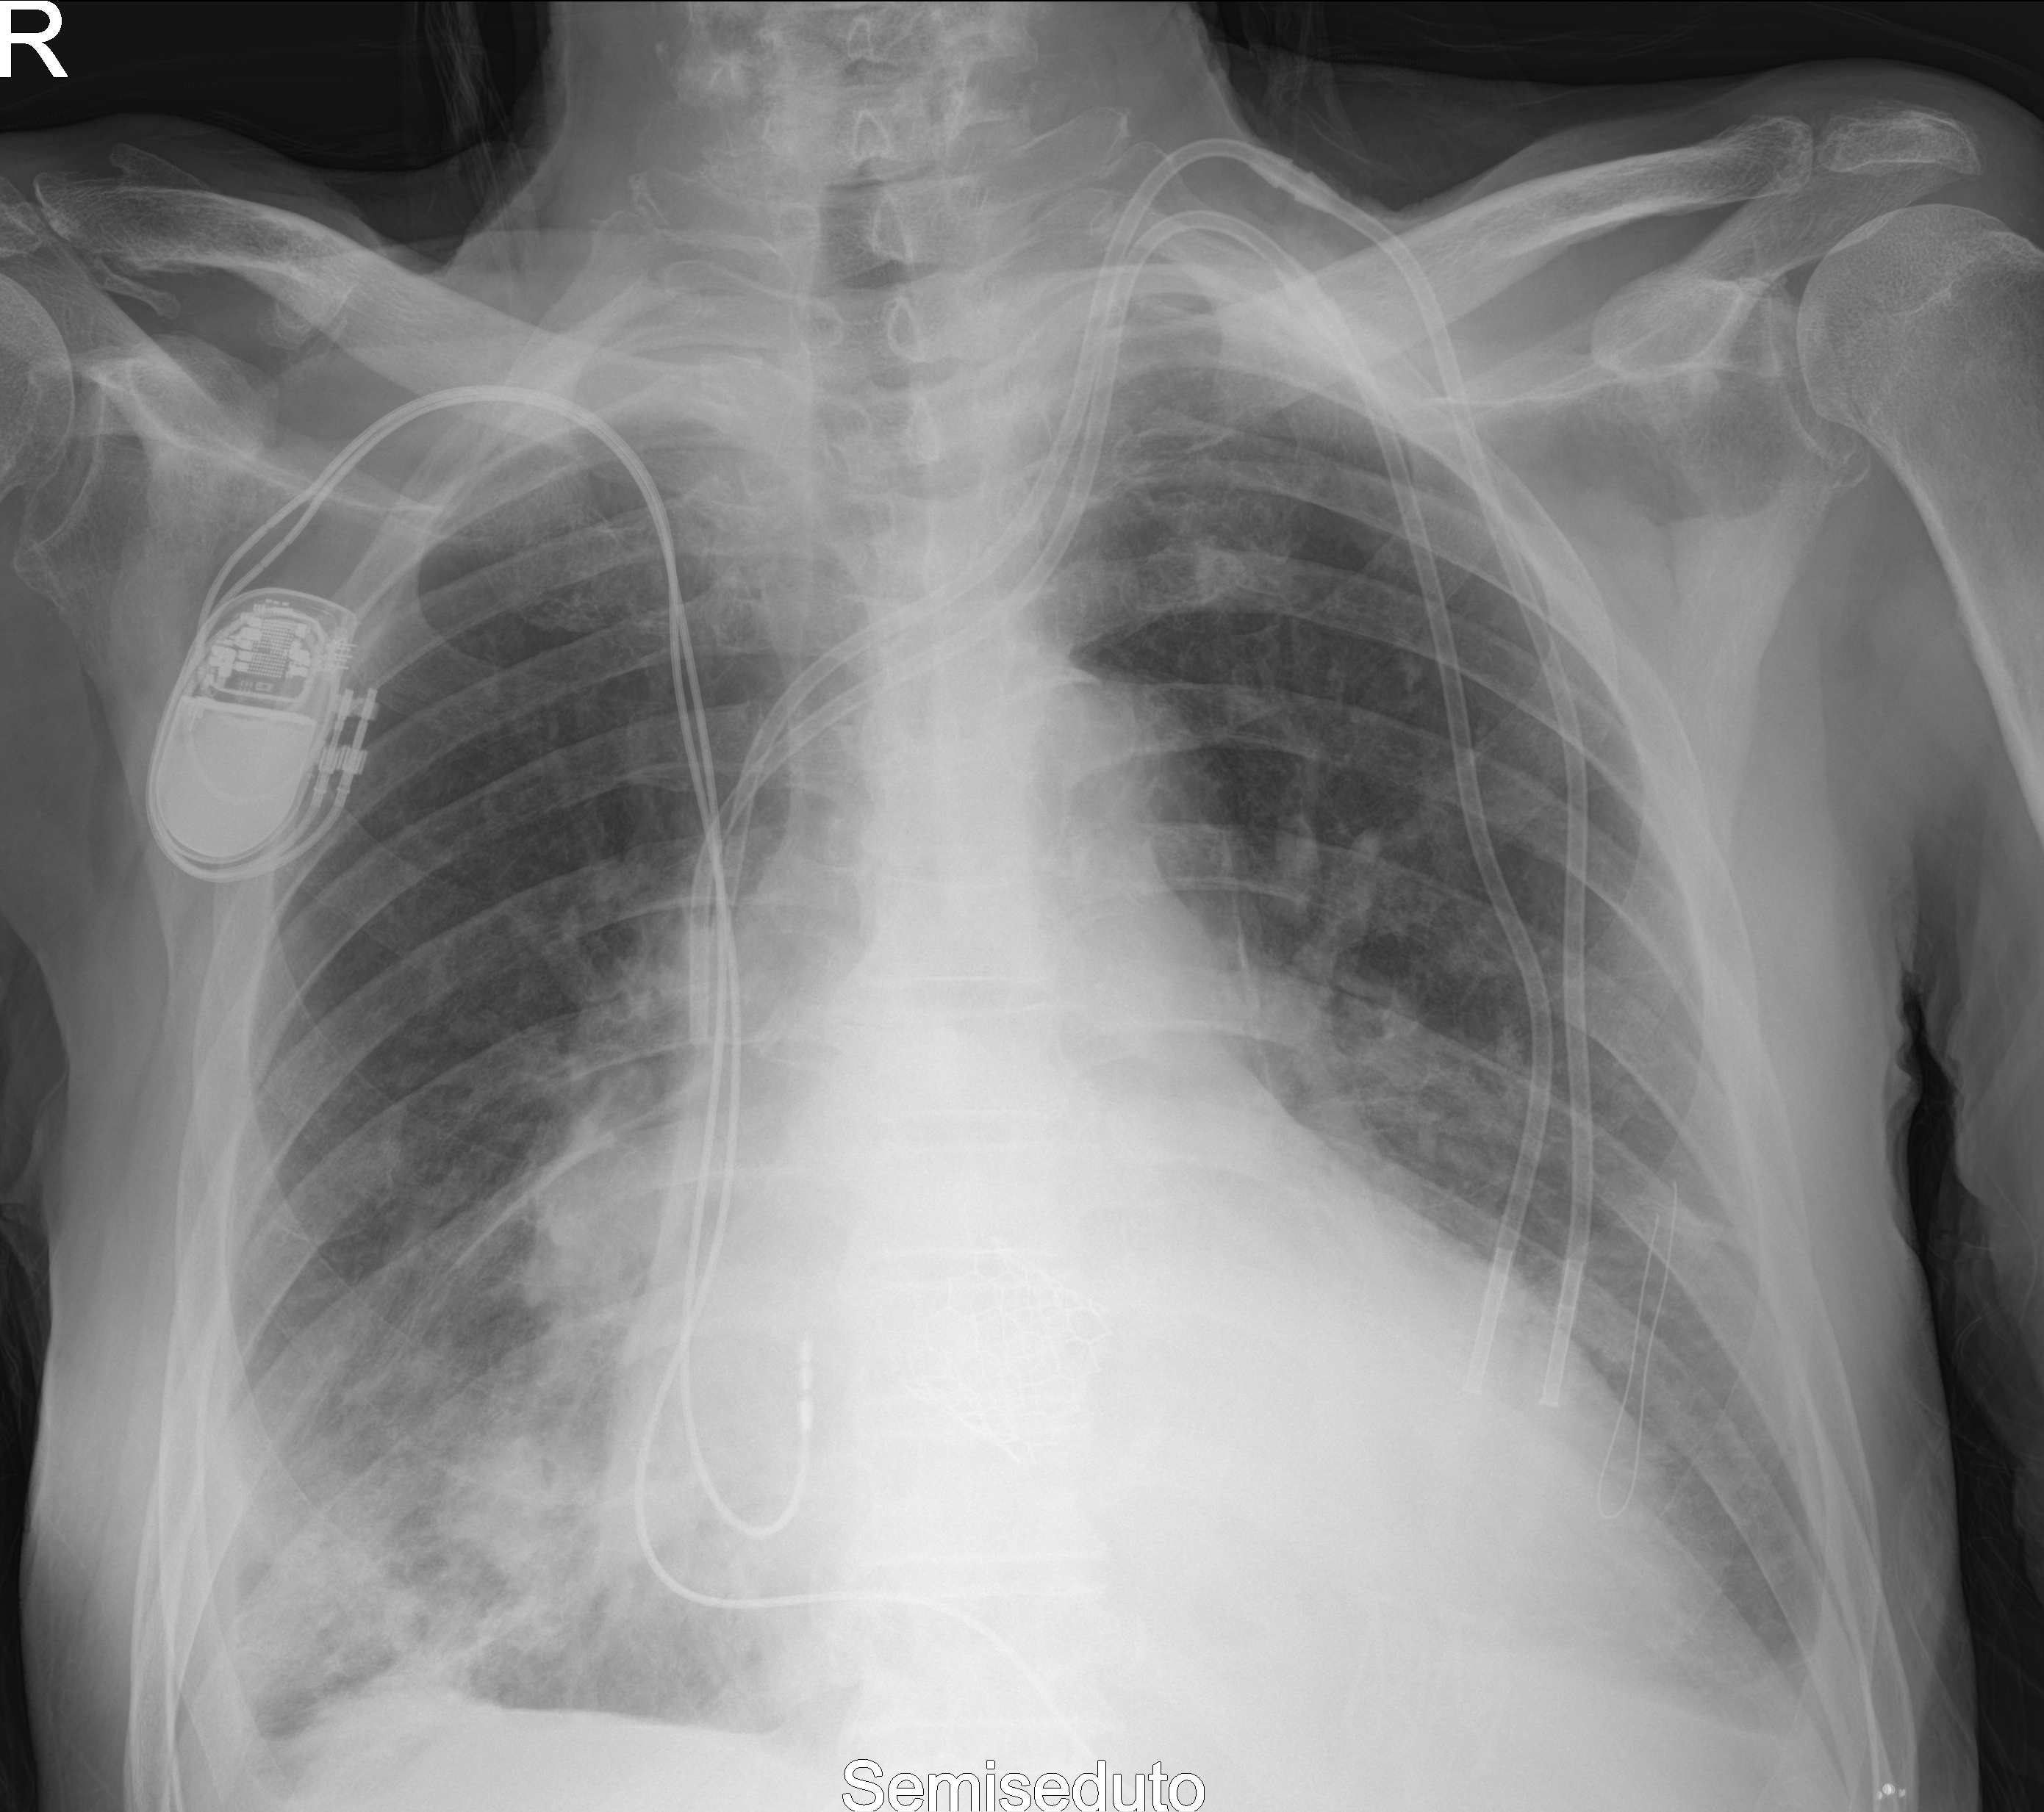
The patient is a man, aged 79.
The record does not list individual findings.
Examination: chest radiograph, single AP (anteroposterior) view.
The nasopharyngeal swab was positive for SARS-CoV-2.